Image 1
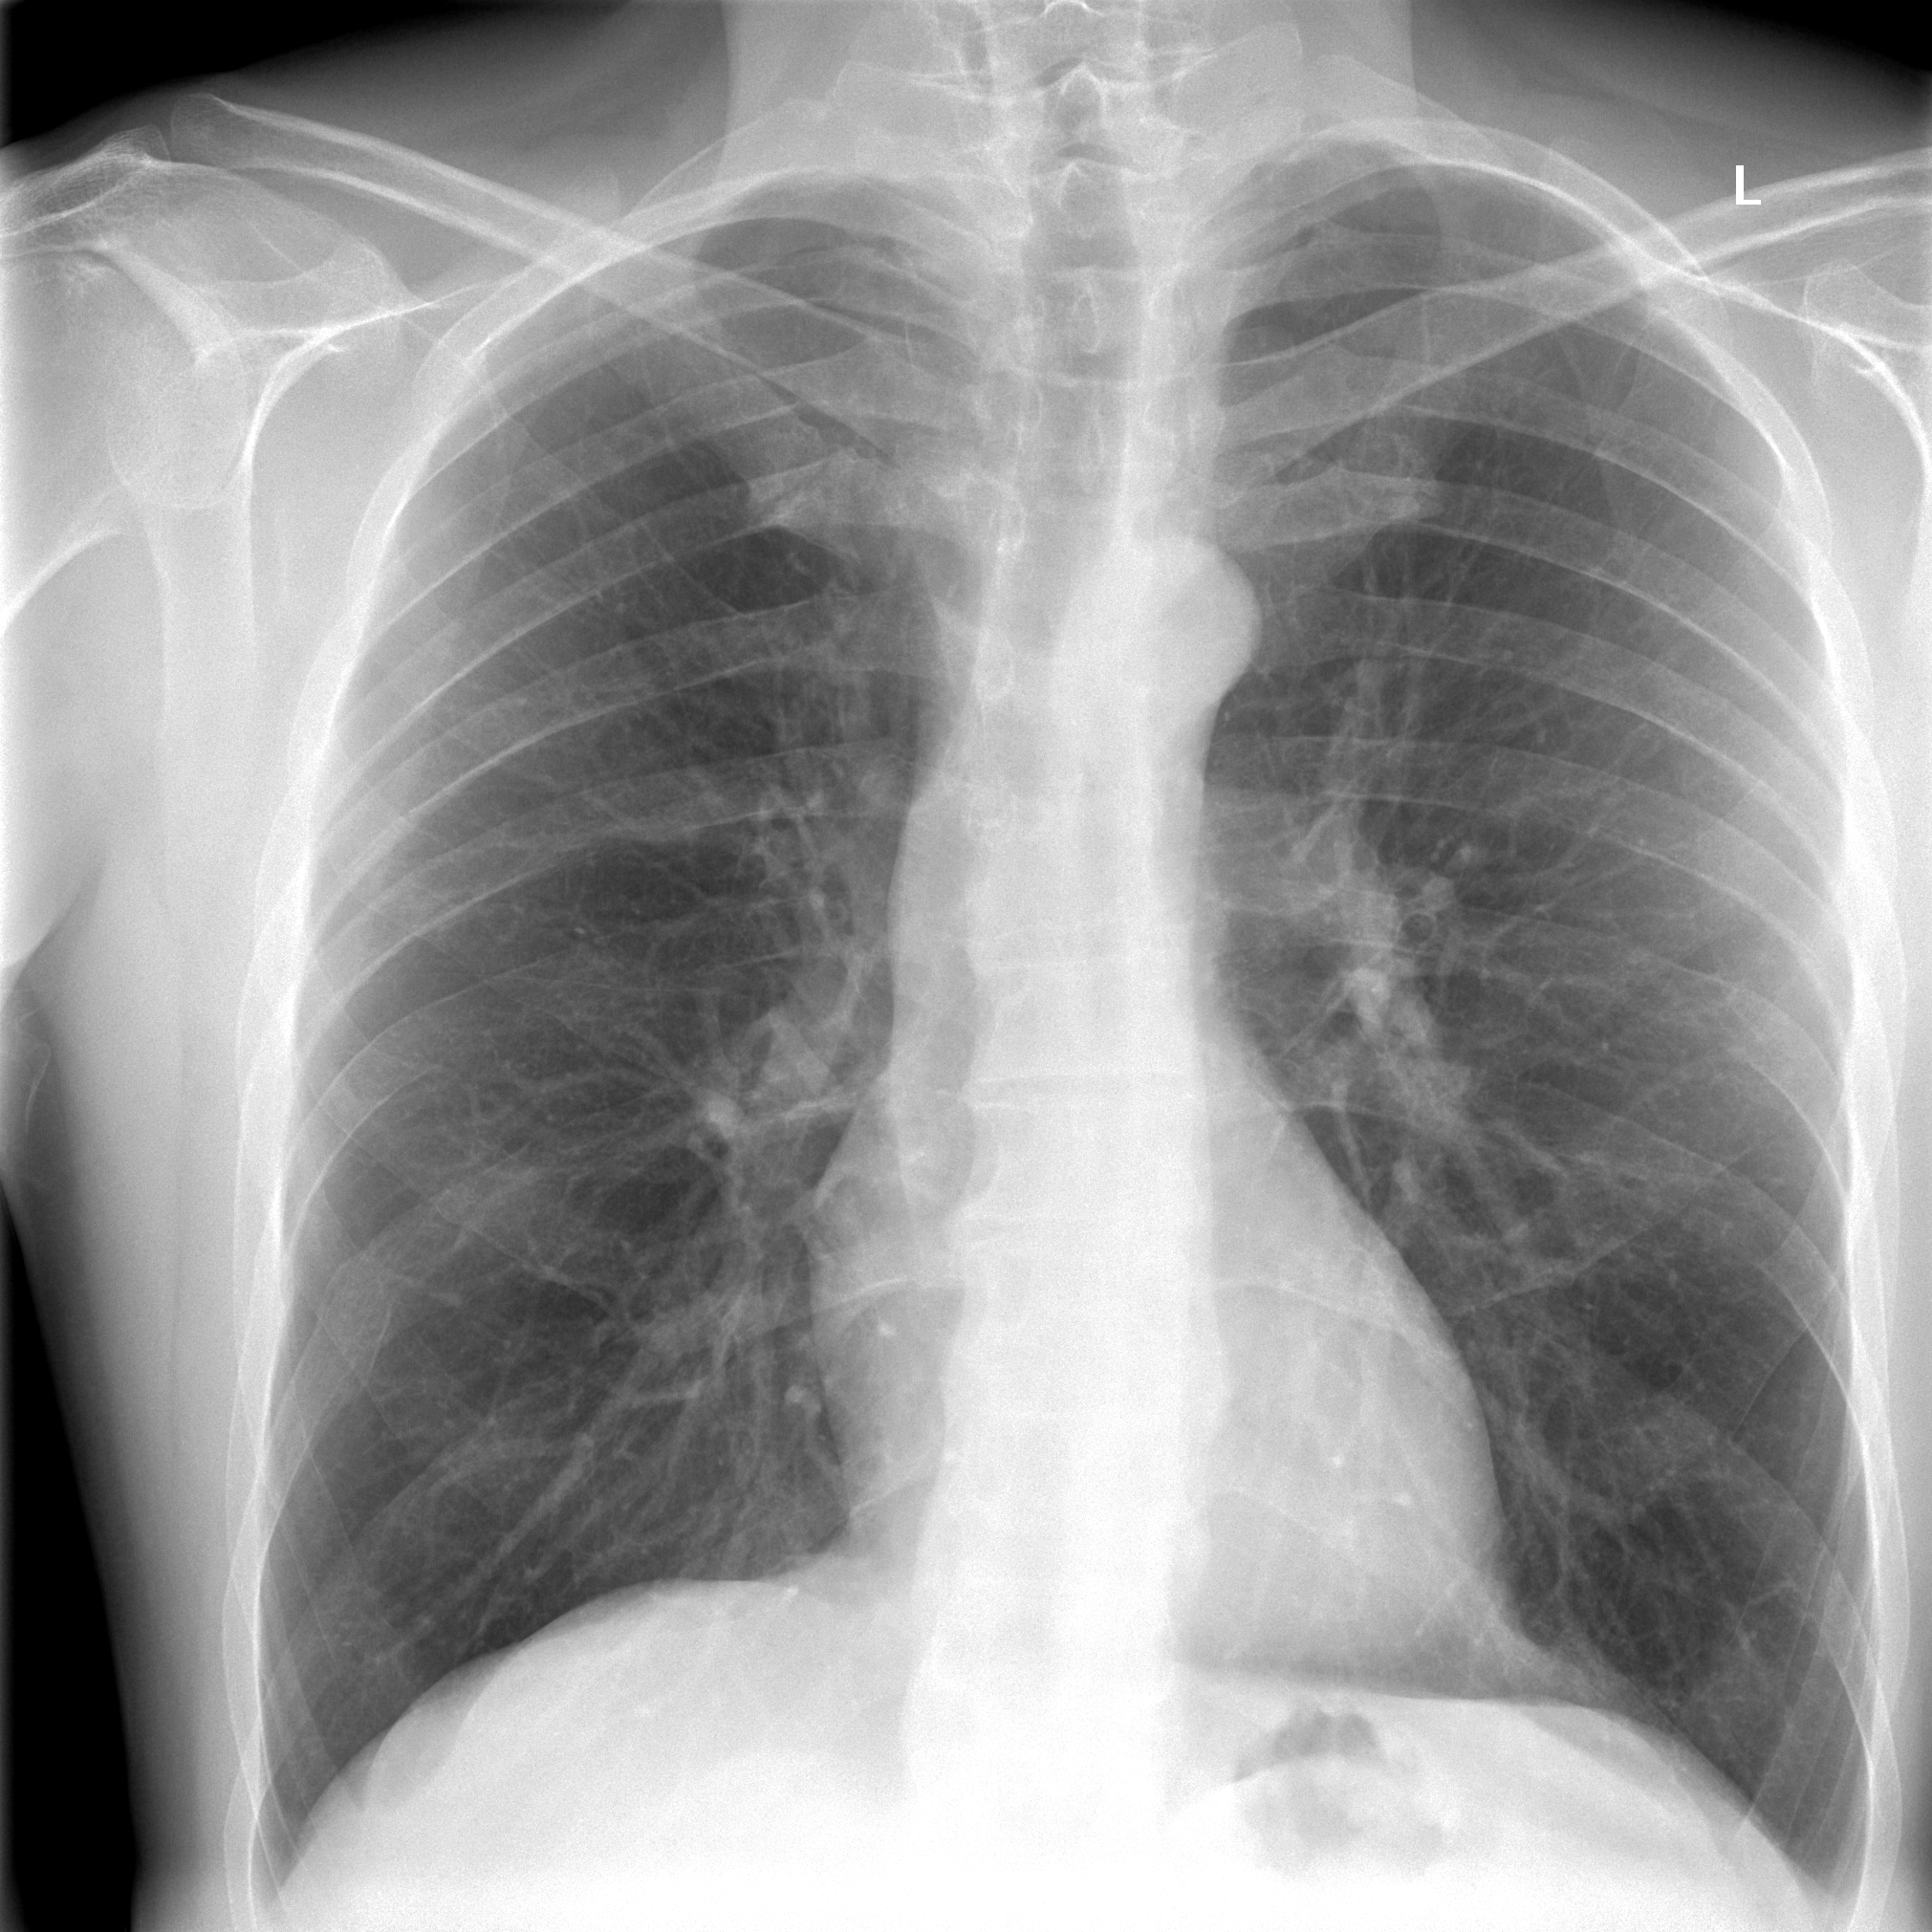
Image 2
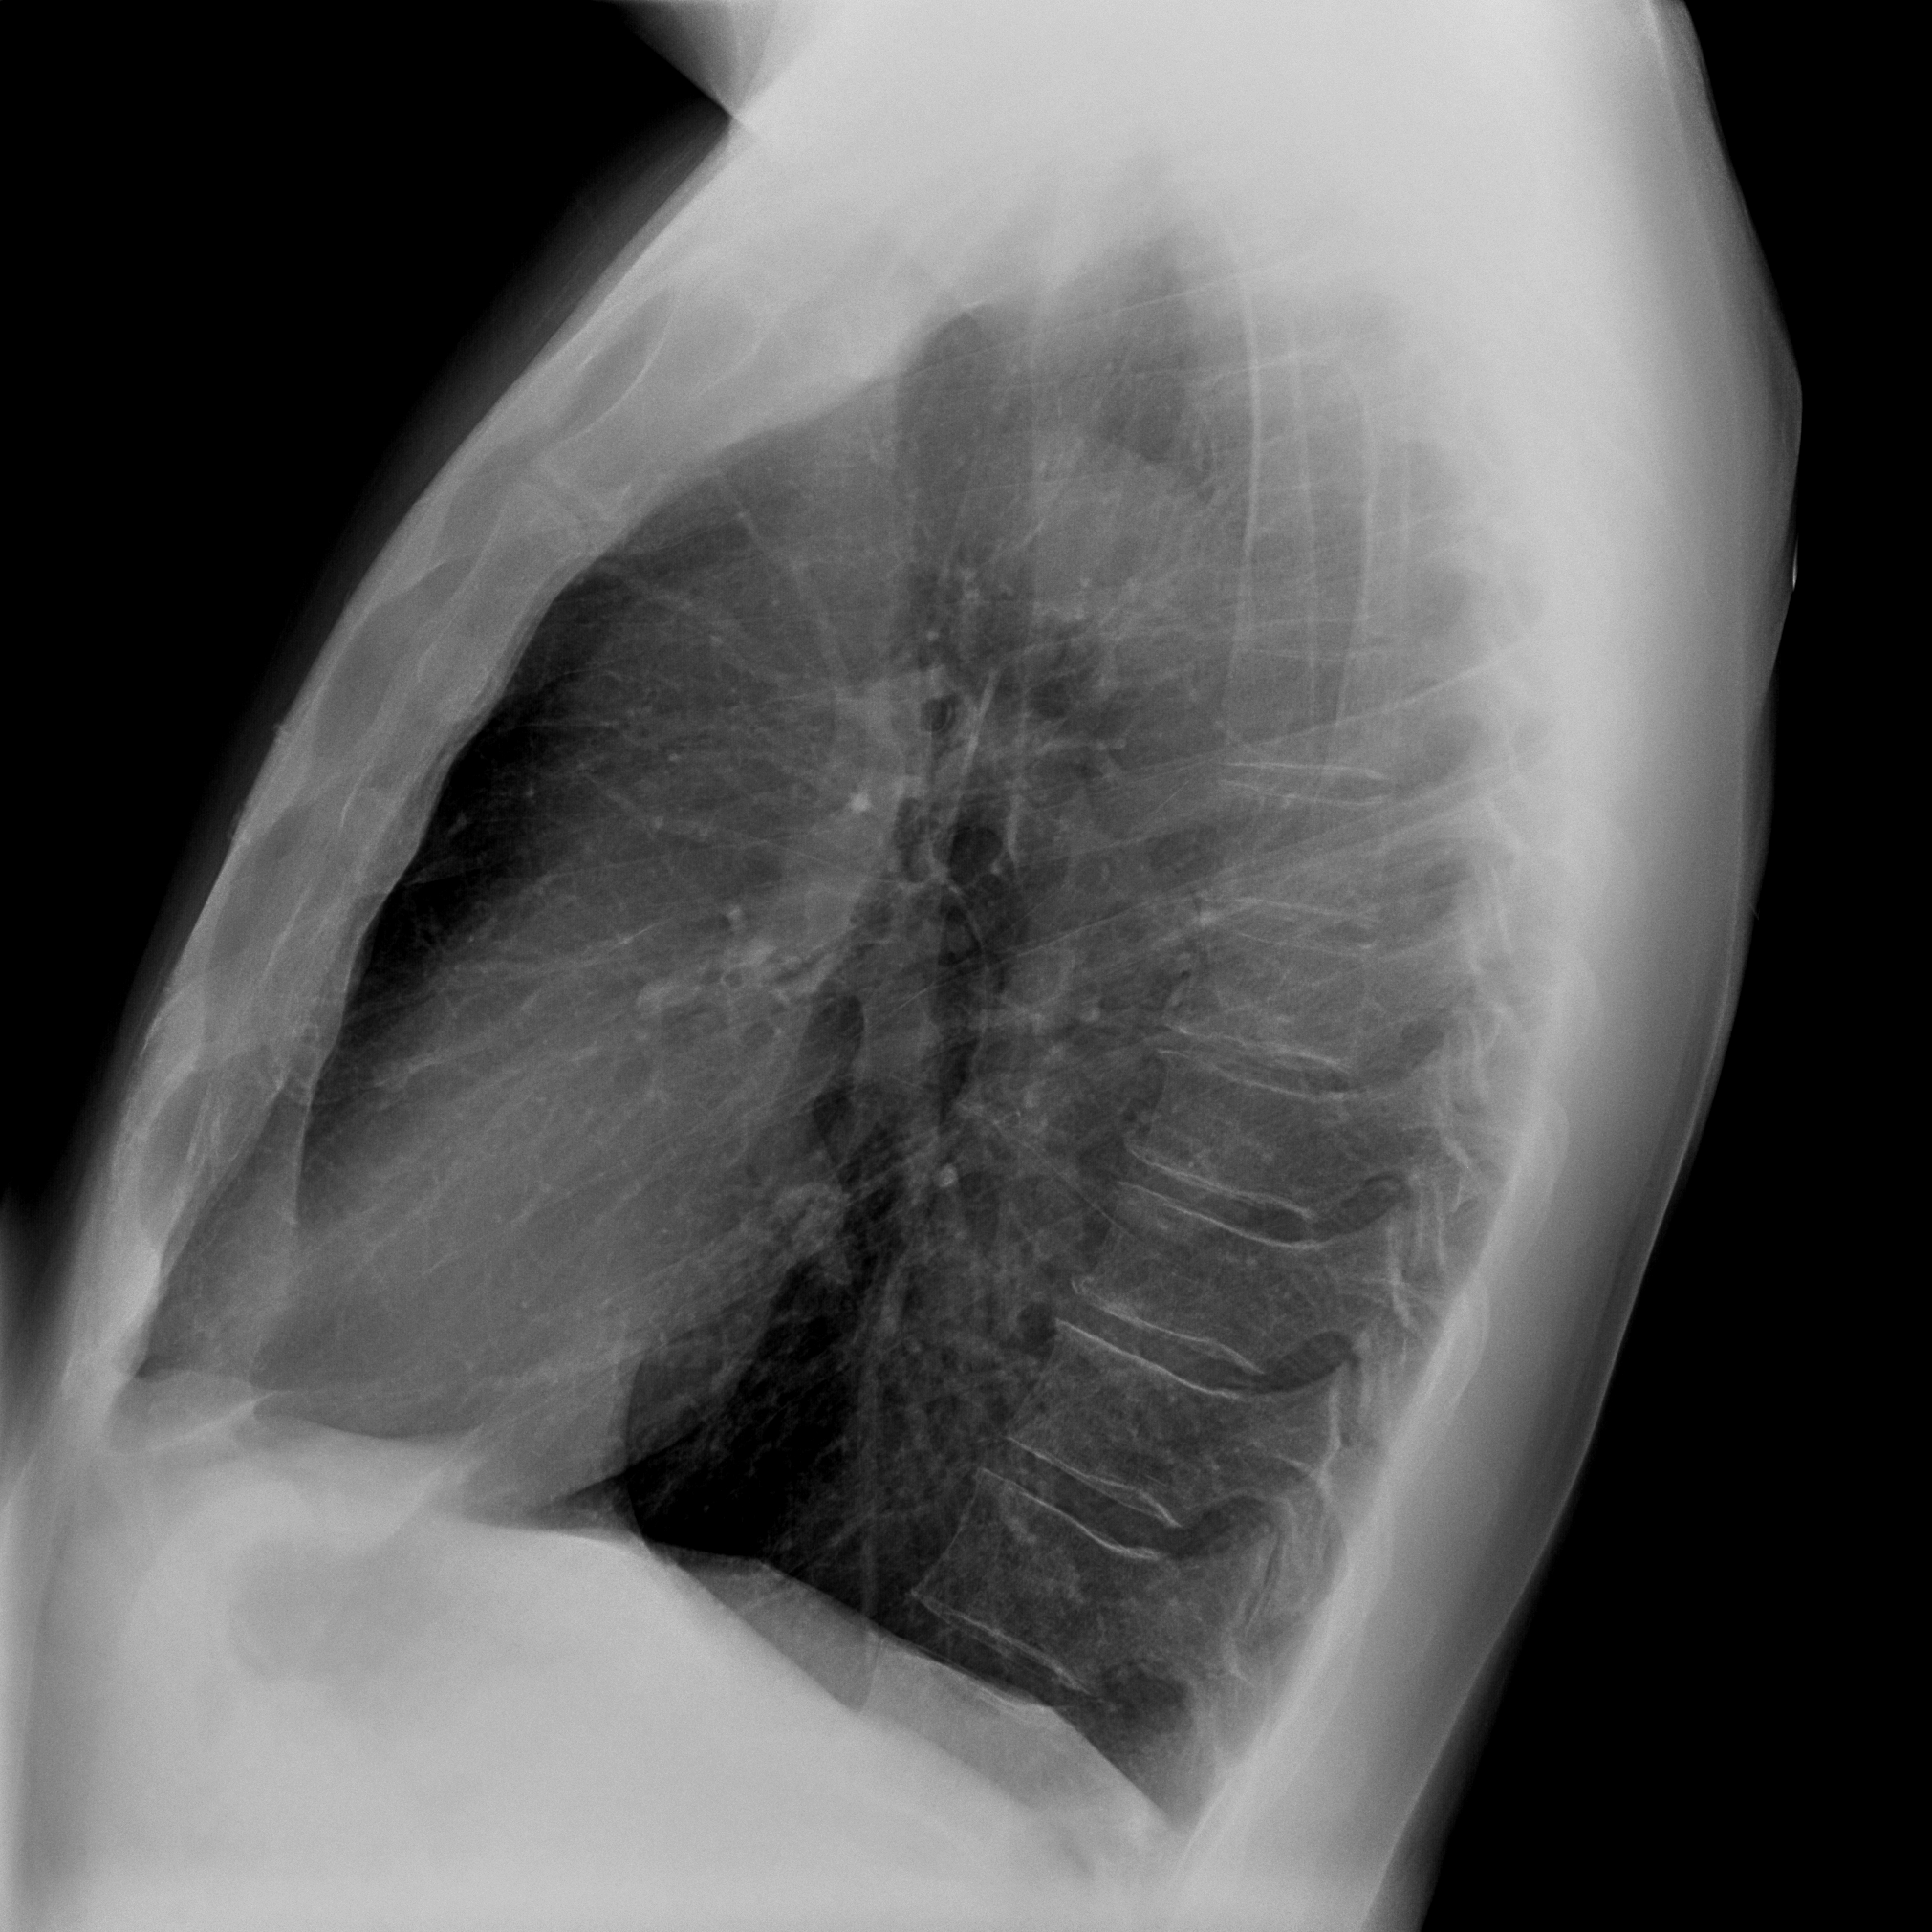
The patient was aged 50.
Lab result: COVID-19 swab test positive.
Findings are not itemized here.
Study: CXR
View: PA (Image 1), lateral (Image 2)
Patient sex: male
Finding label: radiological finding recorded